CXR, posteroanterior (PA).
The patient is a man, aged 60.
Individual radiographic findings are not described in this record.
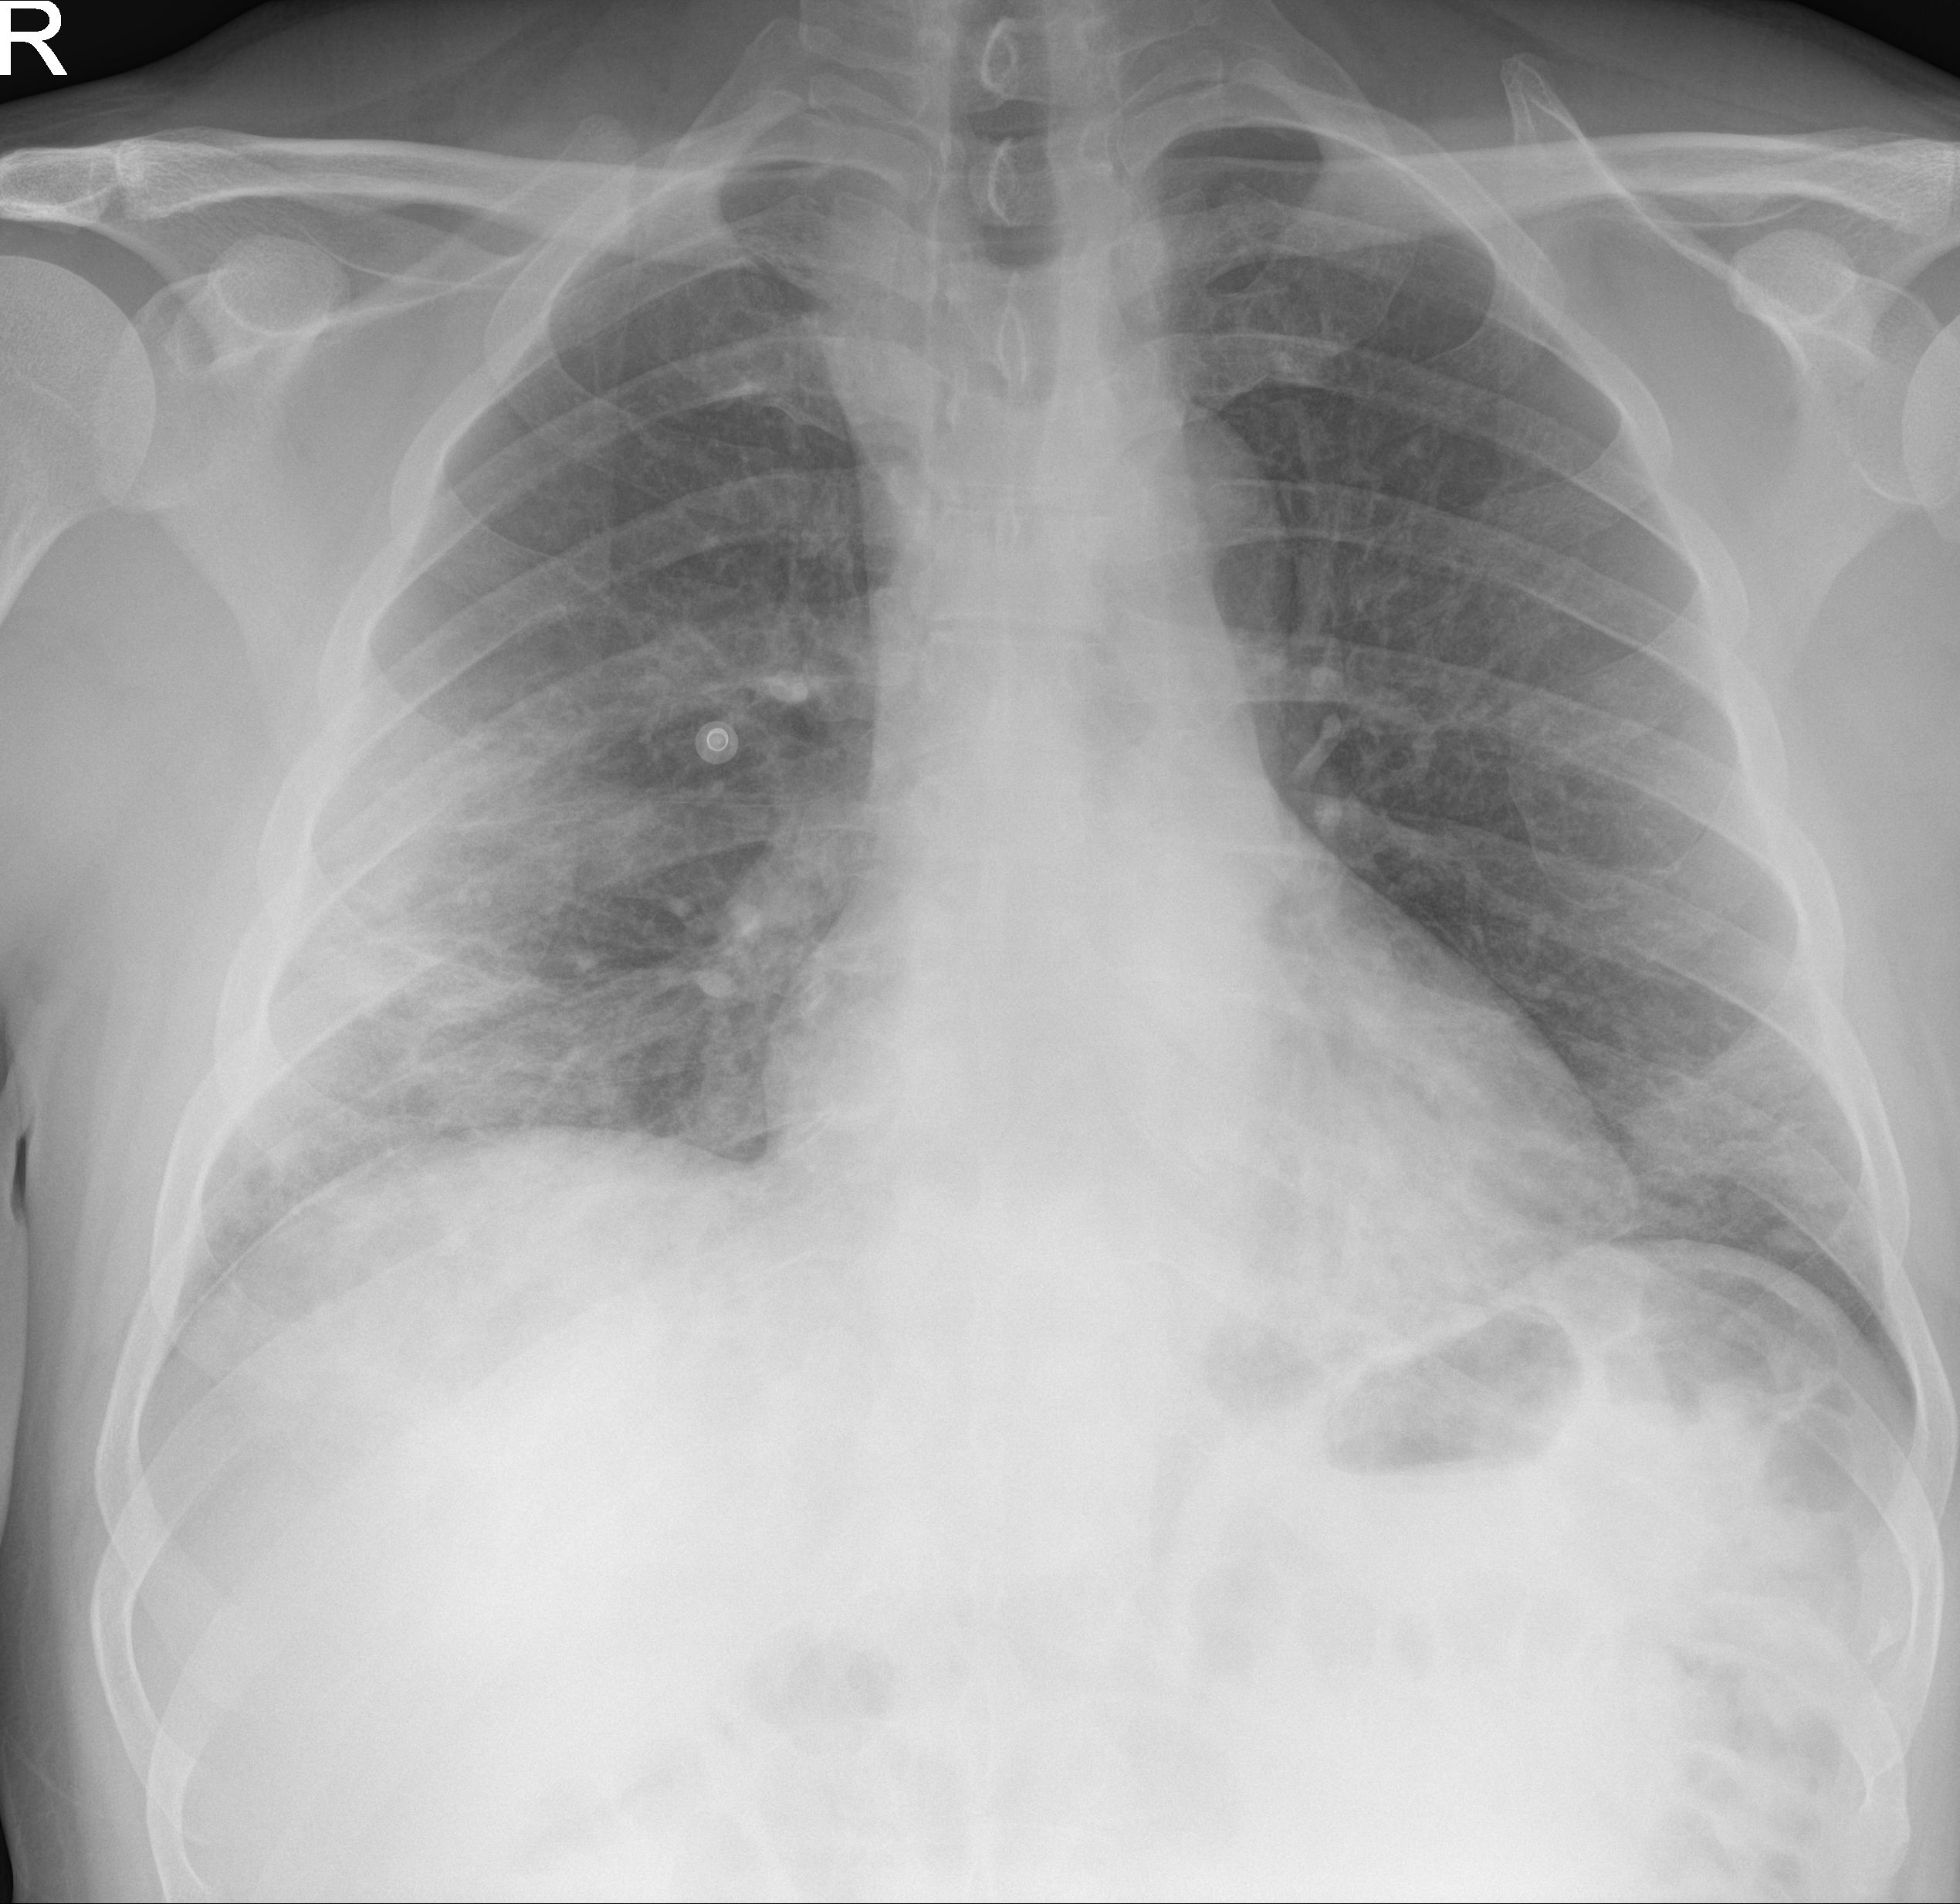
Laboratory testing of a nasopharyngeal swab was positive for SARS-CoV-2.